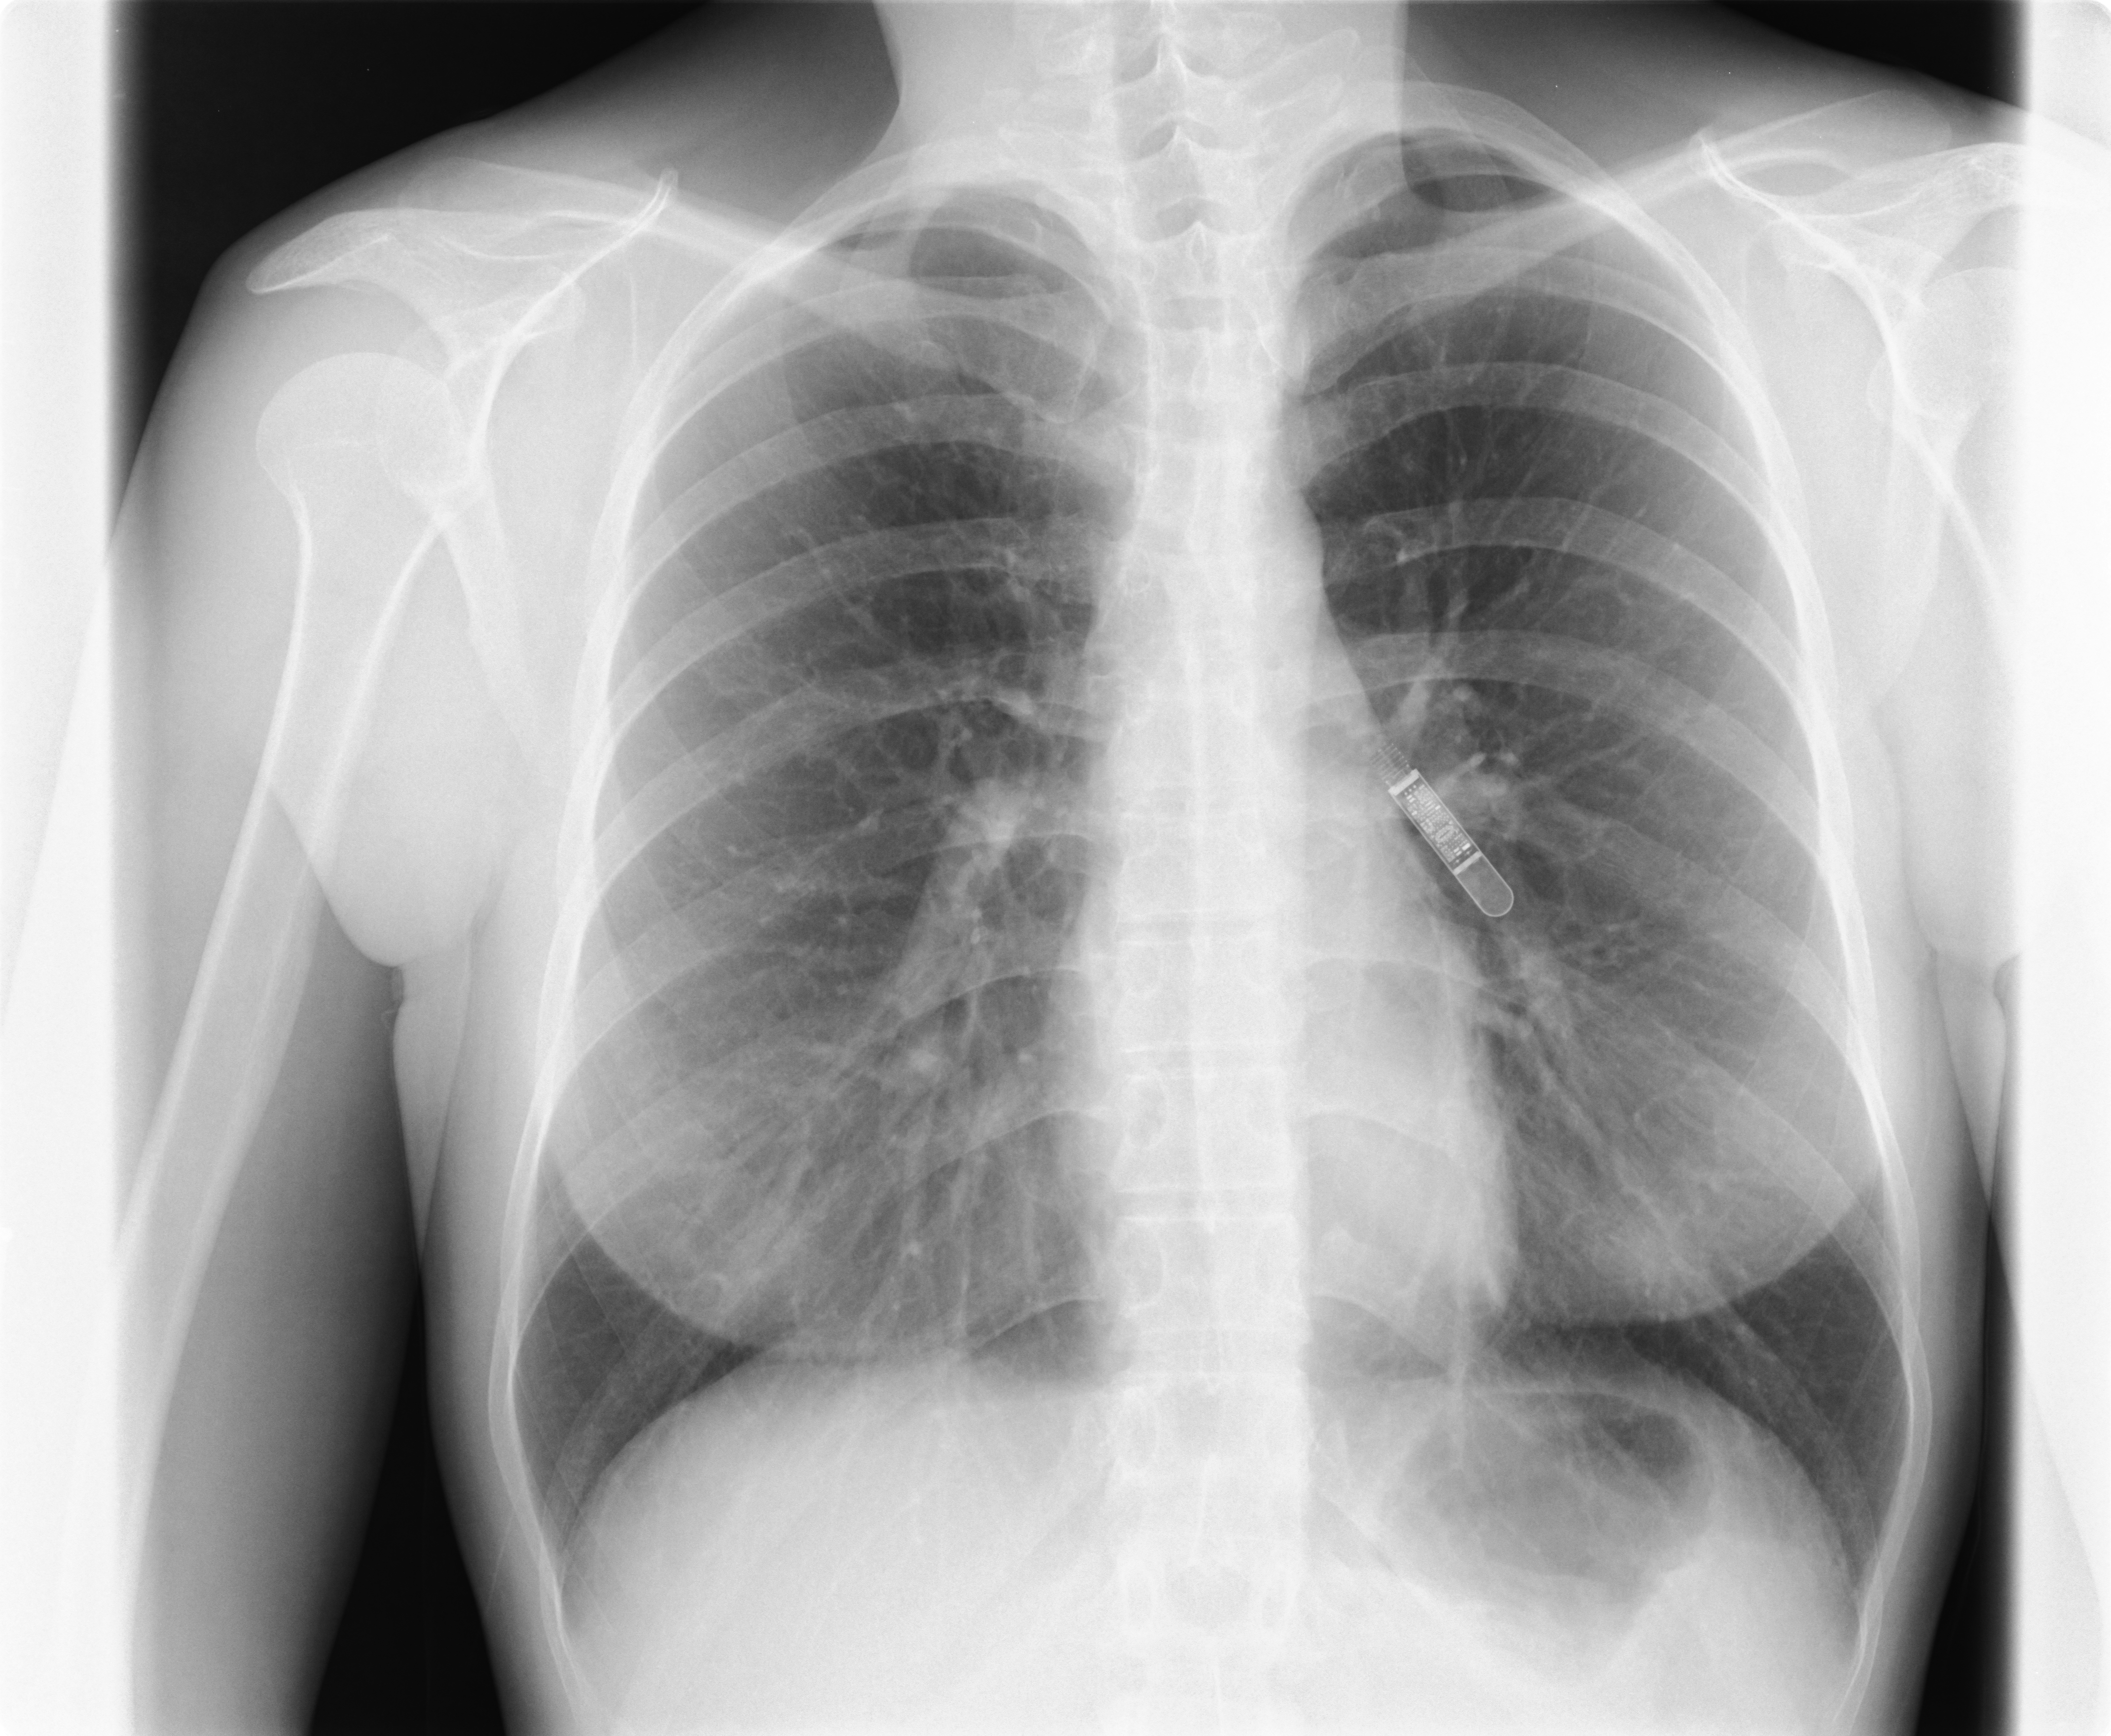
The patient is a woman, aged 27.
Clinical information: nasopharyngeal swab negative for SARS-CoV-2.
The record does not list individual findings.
Chest X-ray.
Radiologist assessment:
No apparent lung pathology.